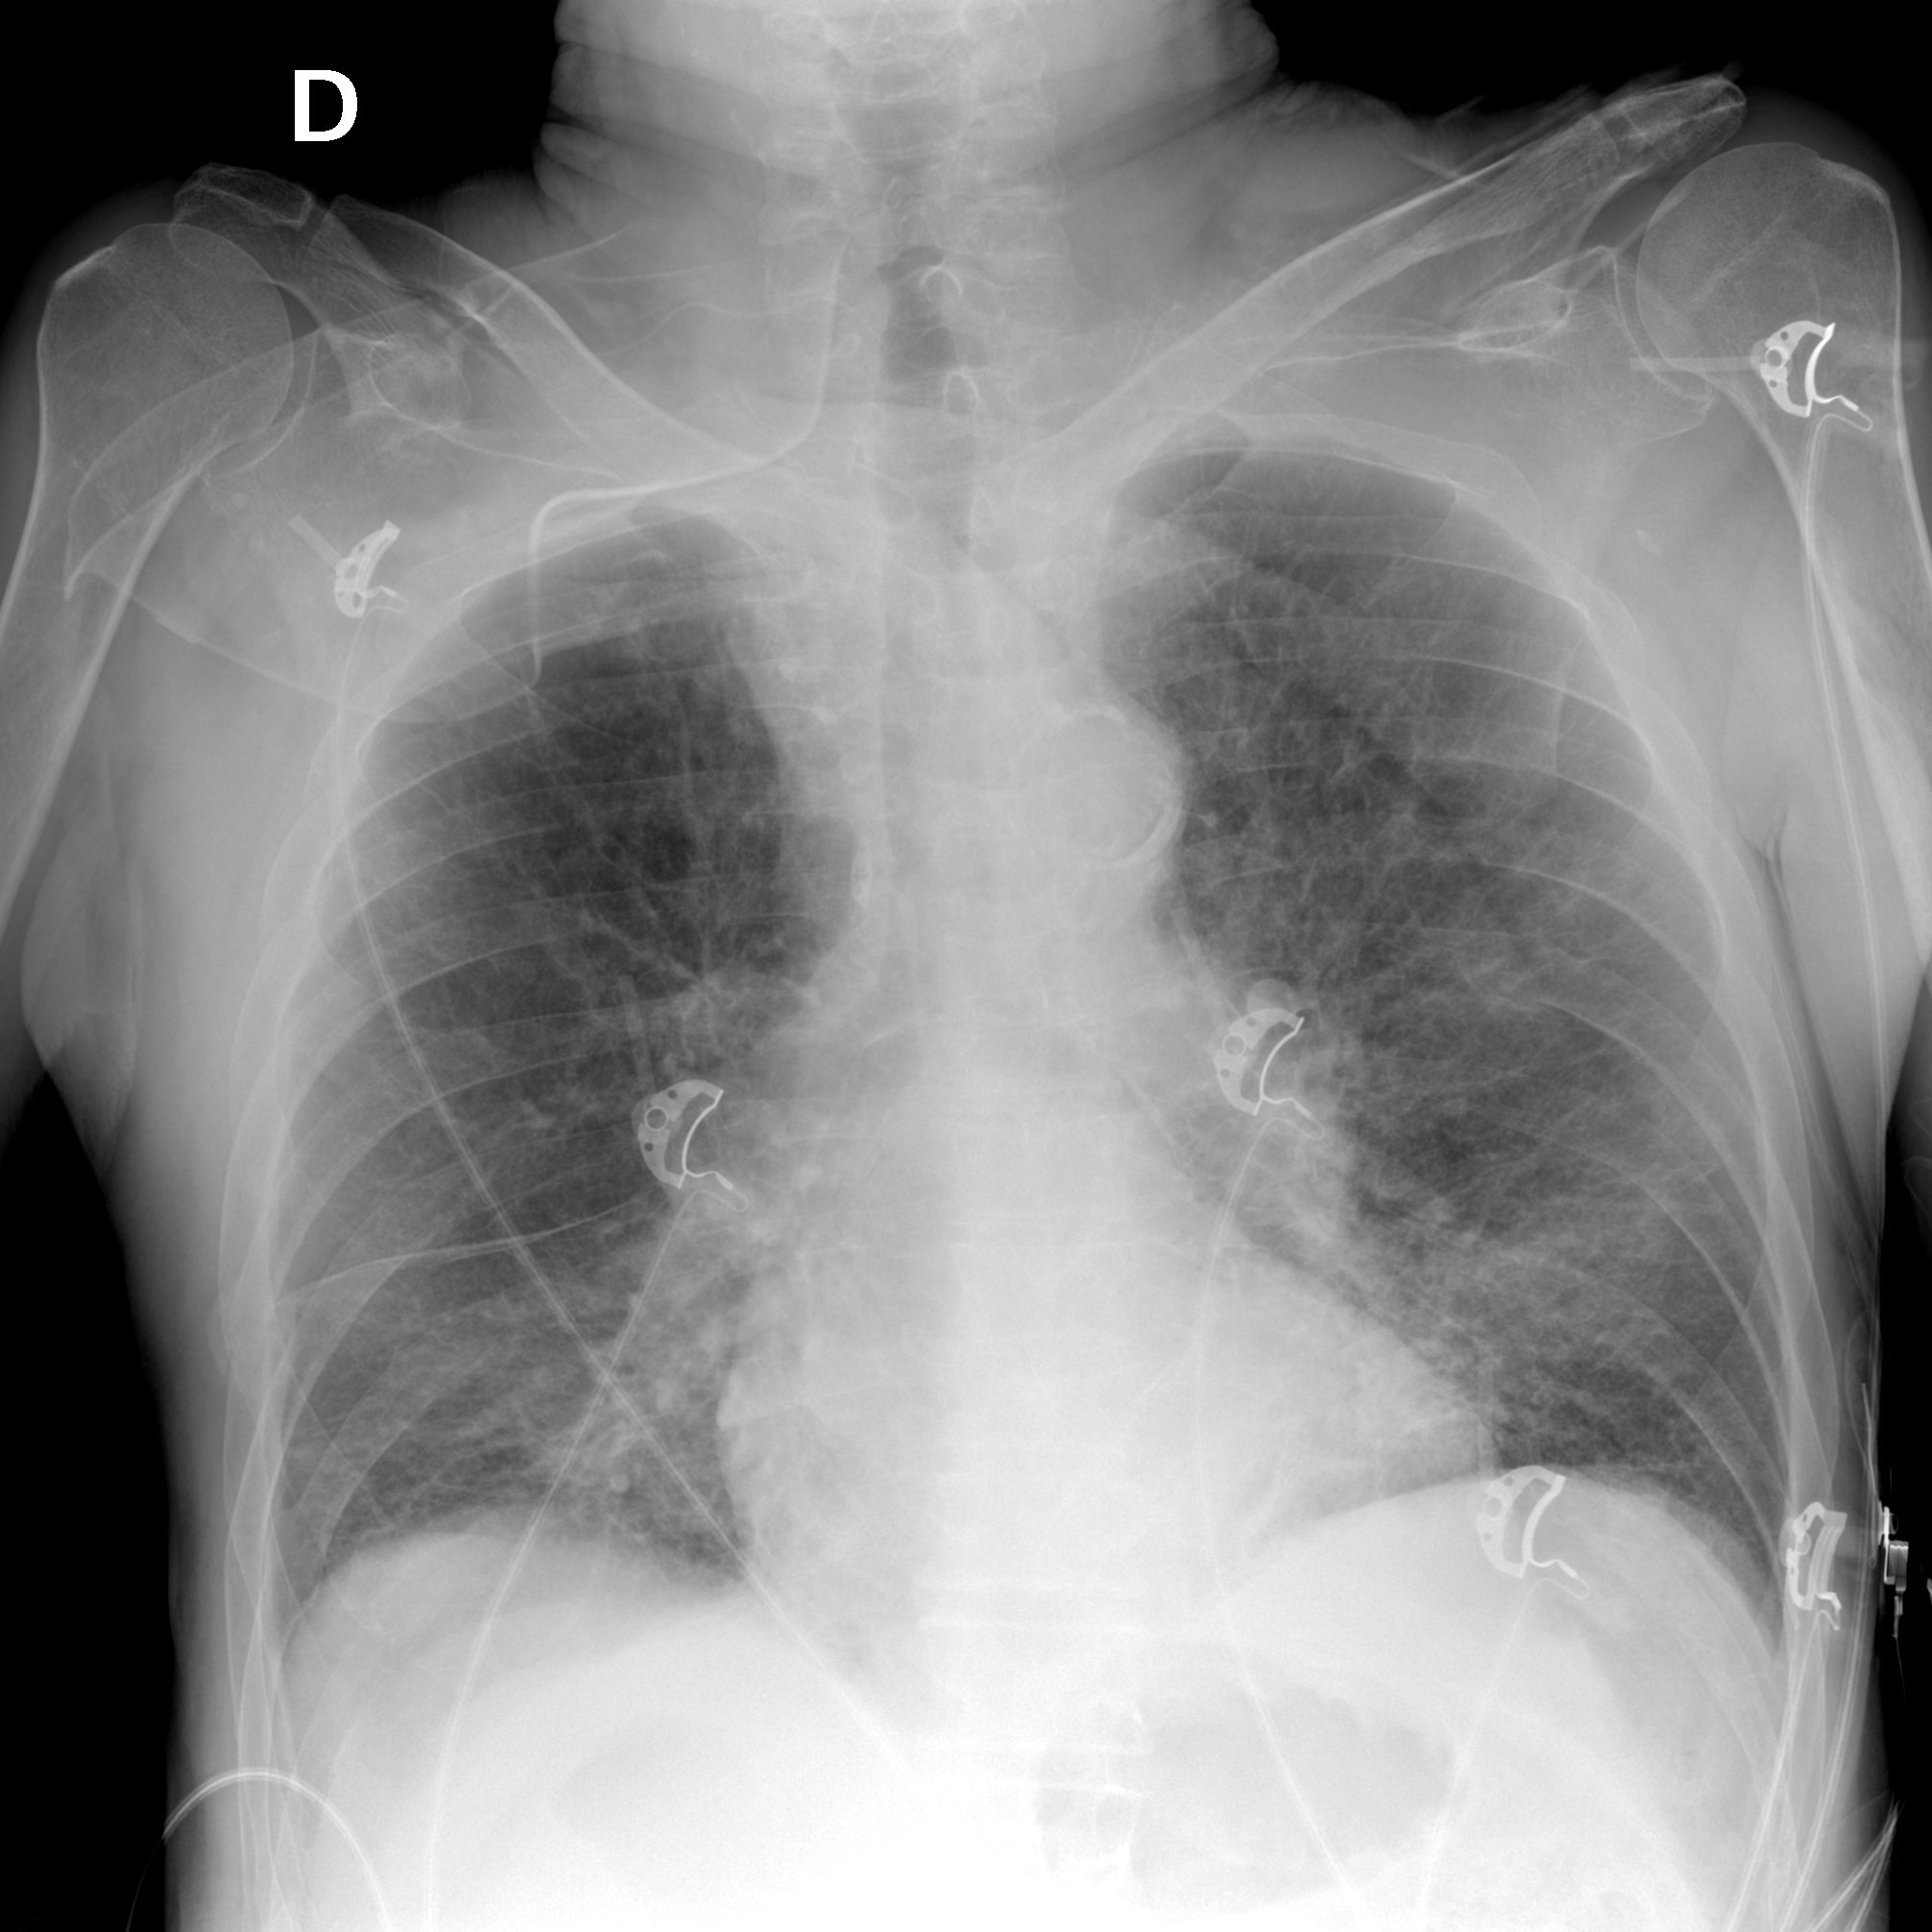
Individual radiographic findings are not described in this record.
Chest X-ray, anteroposterior (AP) projection.
A nasopharyngeal swab confirmed SARS-CoV-2 infection in this patient.